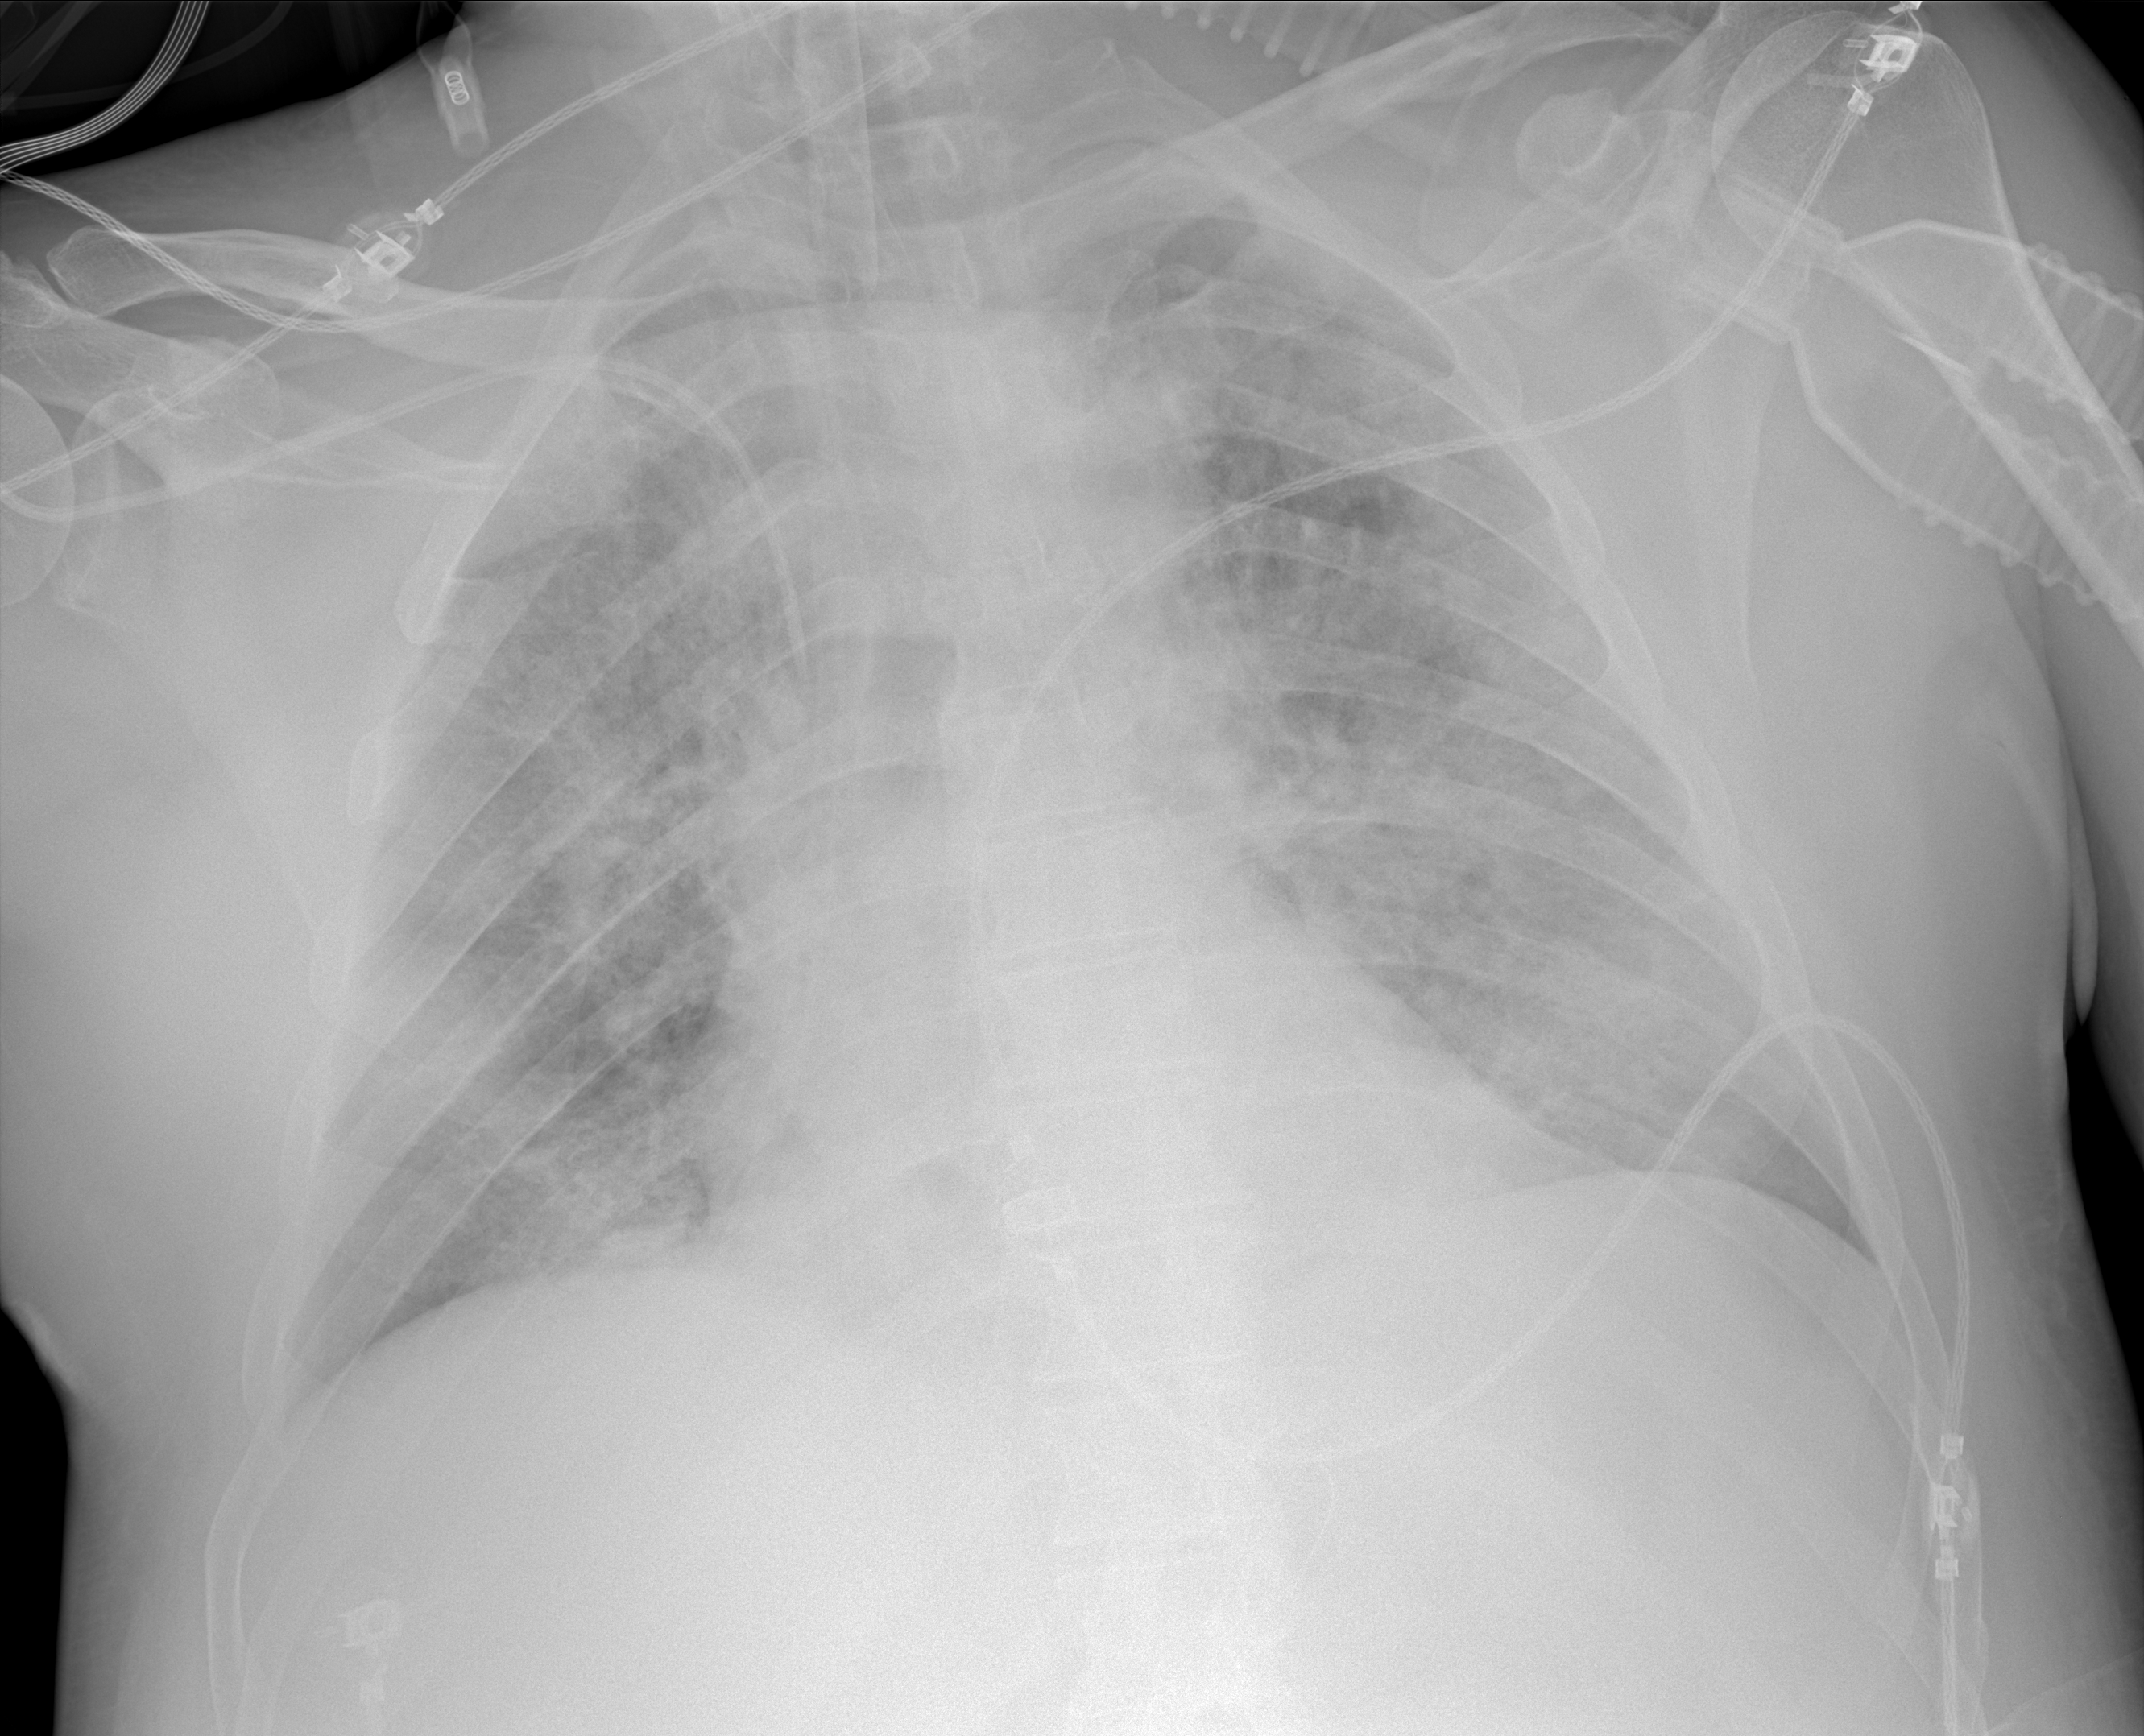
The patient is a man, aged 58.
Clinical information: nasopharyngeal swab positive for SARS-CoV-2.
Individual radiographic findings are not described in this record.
CXR, anteroposterior (AP).
A radiological abnormality was recorded on review by radiologists.